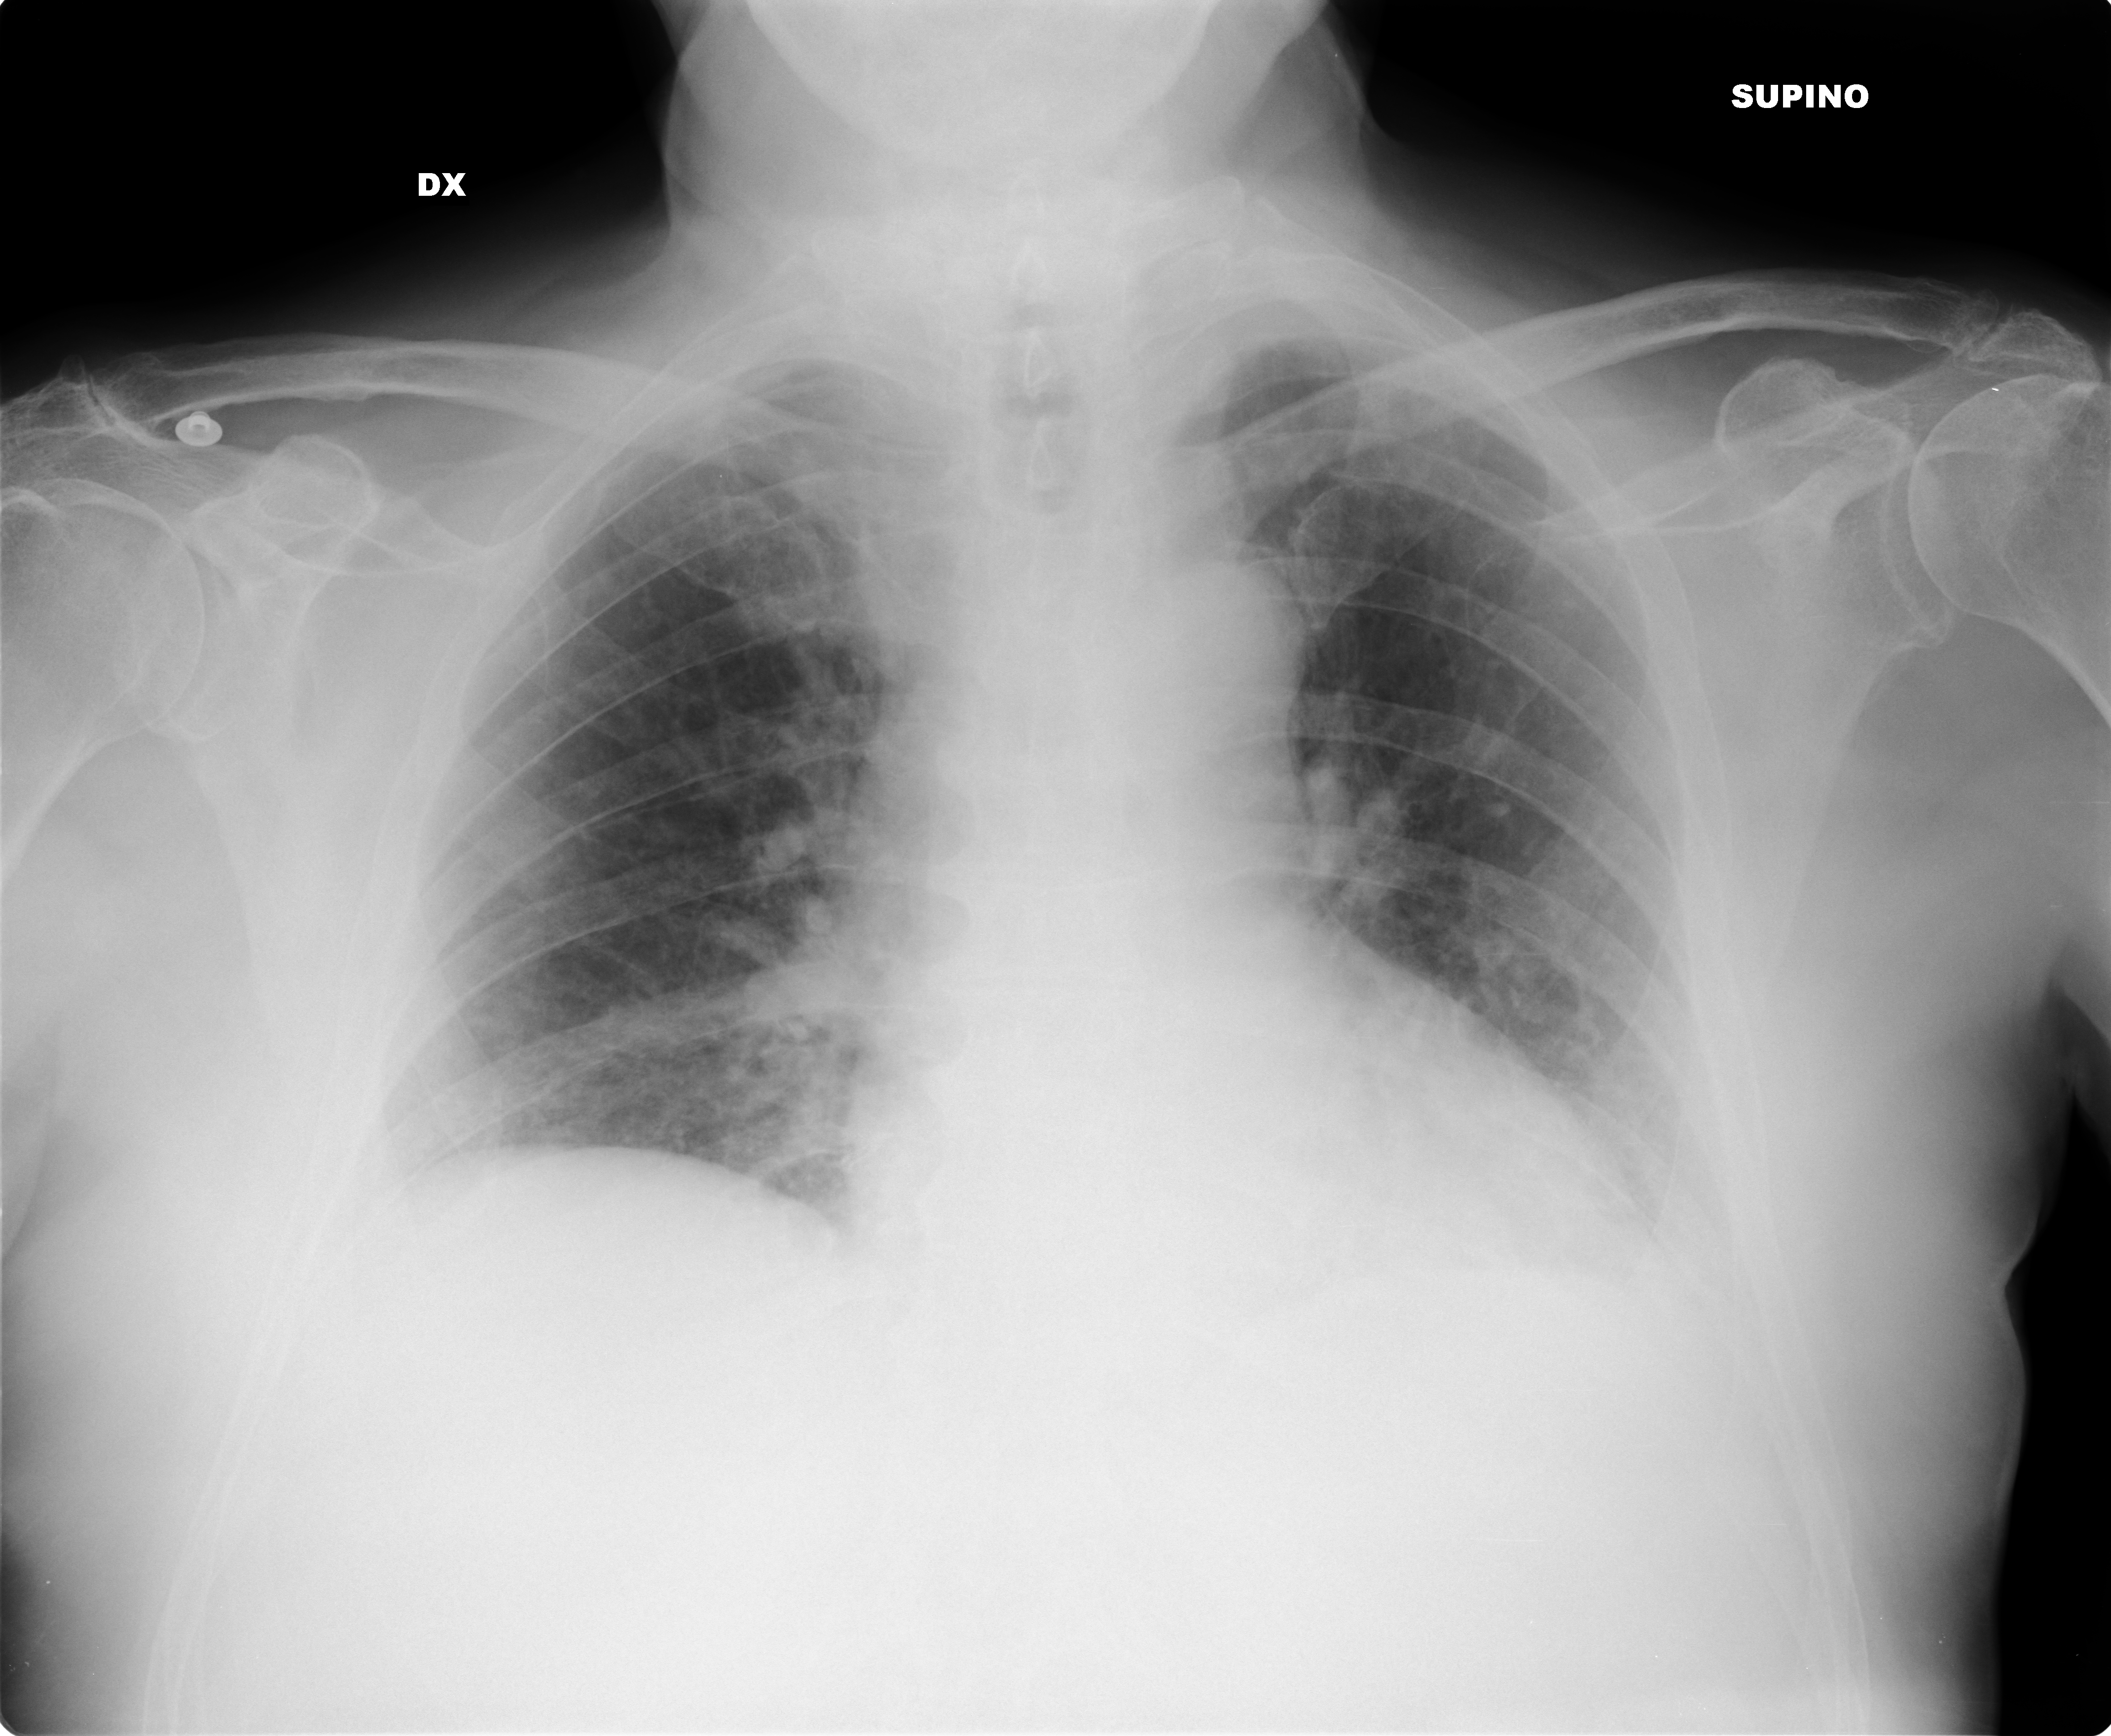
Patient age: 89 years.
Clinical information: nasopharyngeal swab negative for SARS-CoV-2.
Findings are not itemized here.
Examination: CXR
Sex: male
Radiologist review: no apparent lung pathology